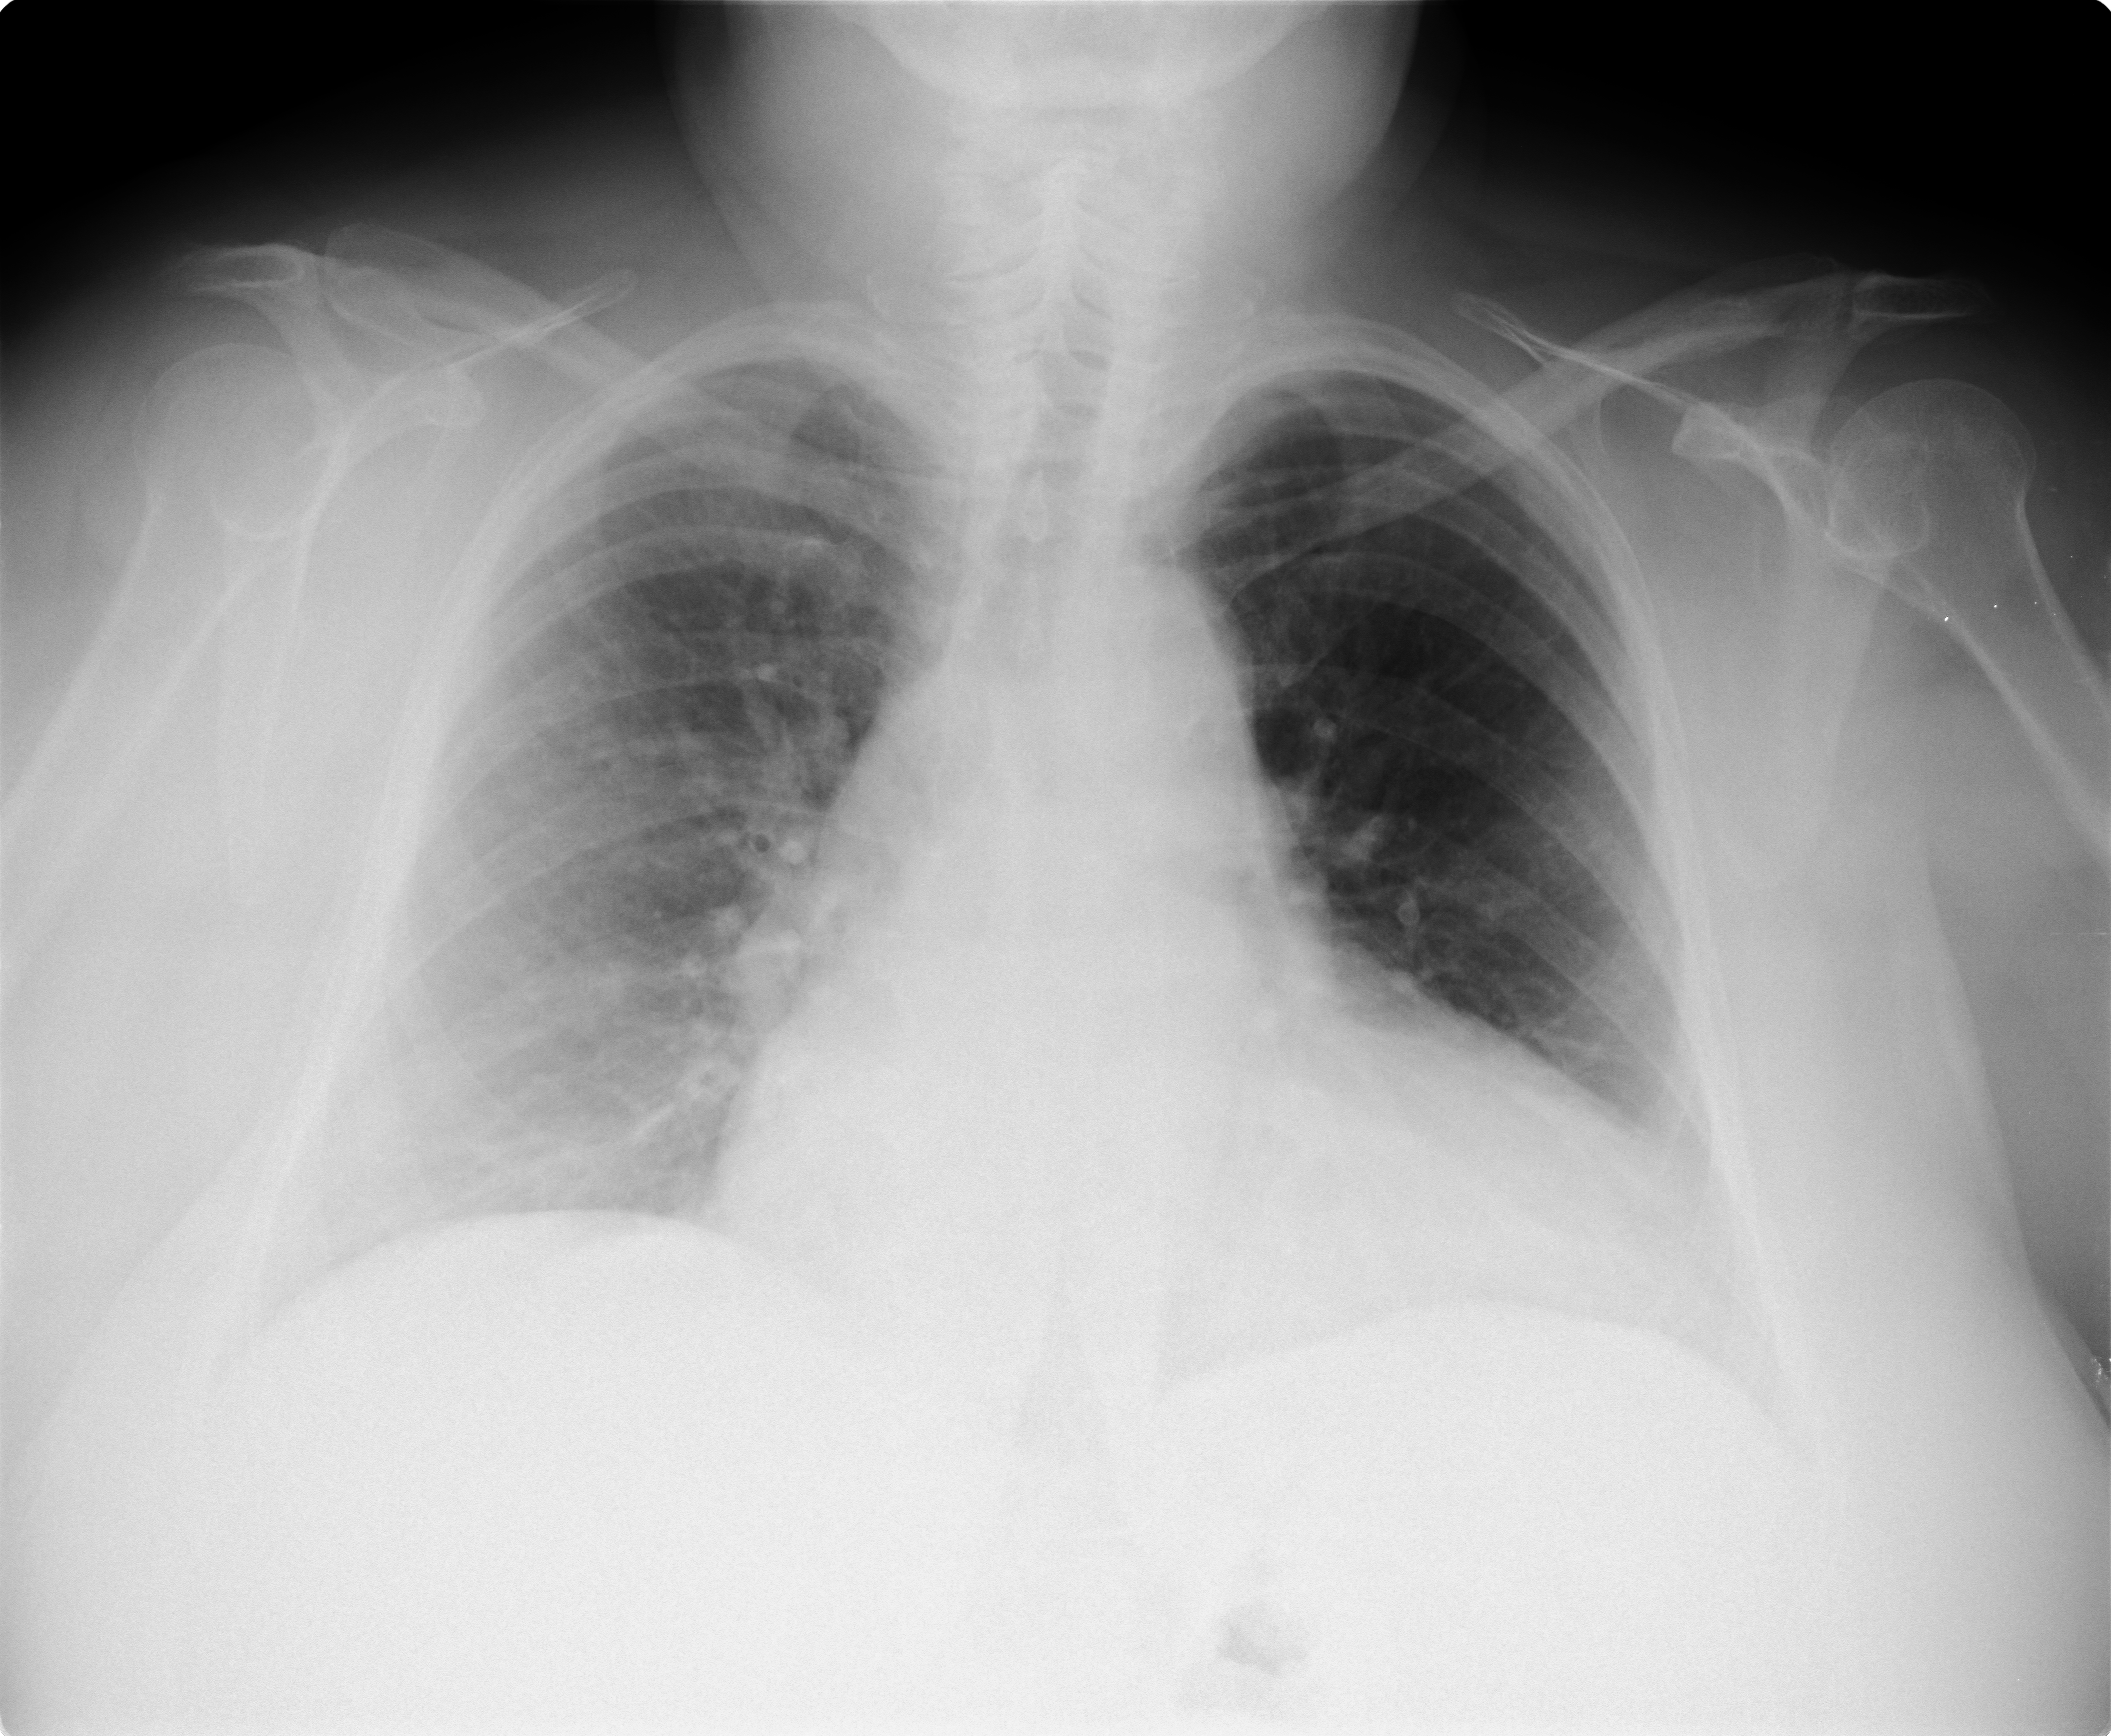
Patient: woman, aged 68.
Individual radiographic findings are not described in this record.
Chest X-ray (CXR).
The radiologists saw no apparent lung abnormality.
The patient tested negative for COVID-19 on a nasopharyngeal swab.